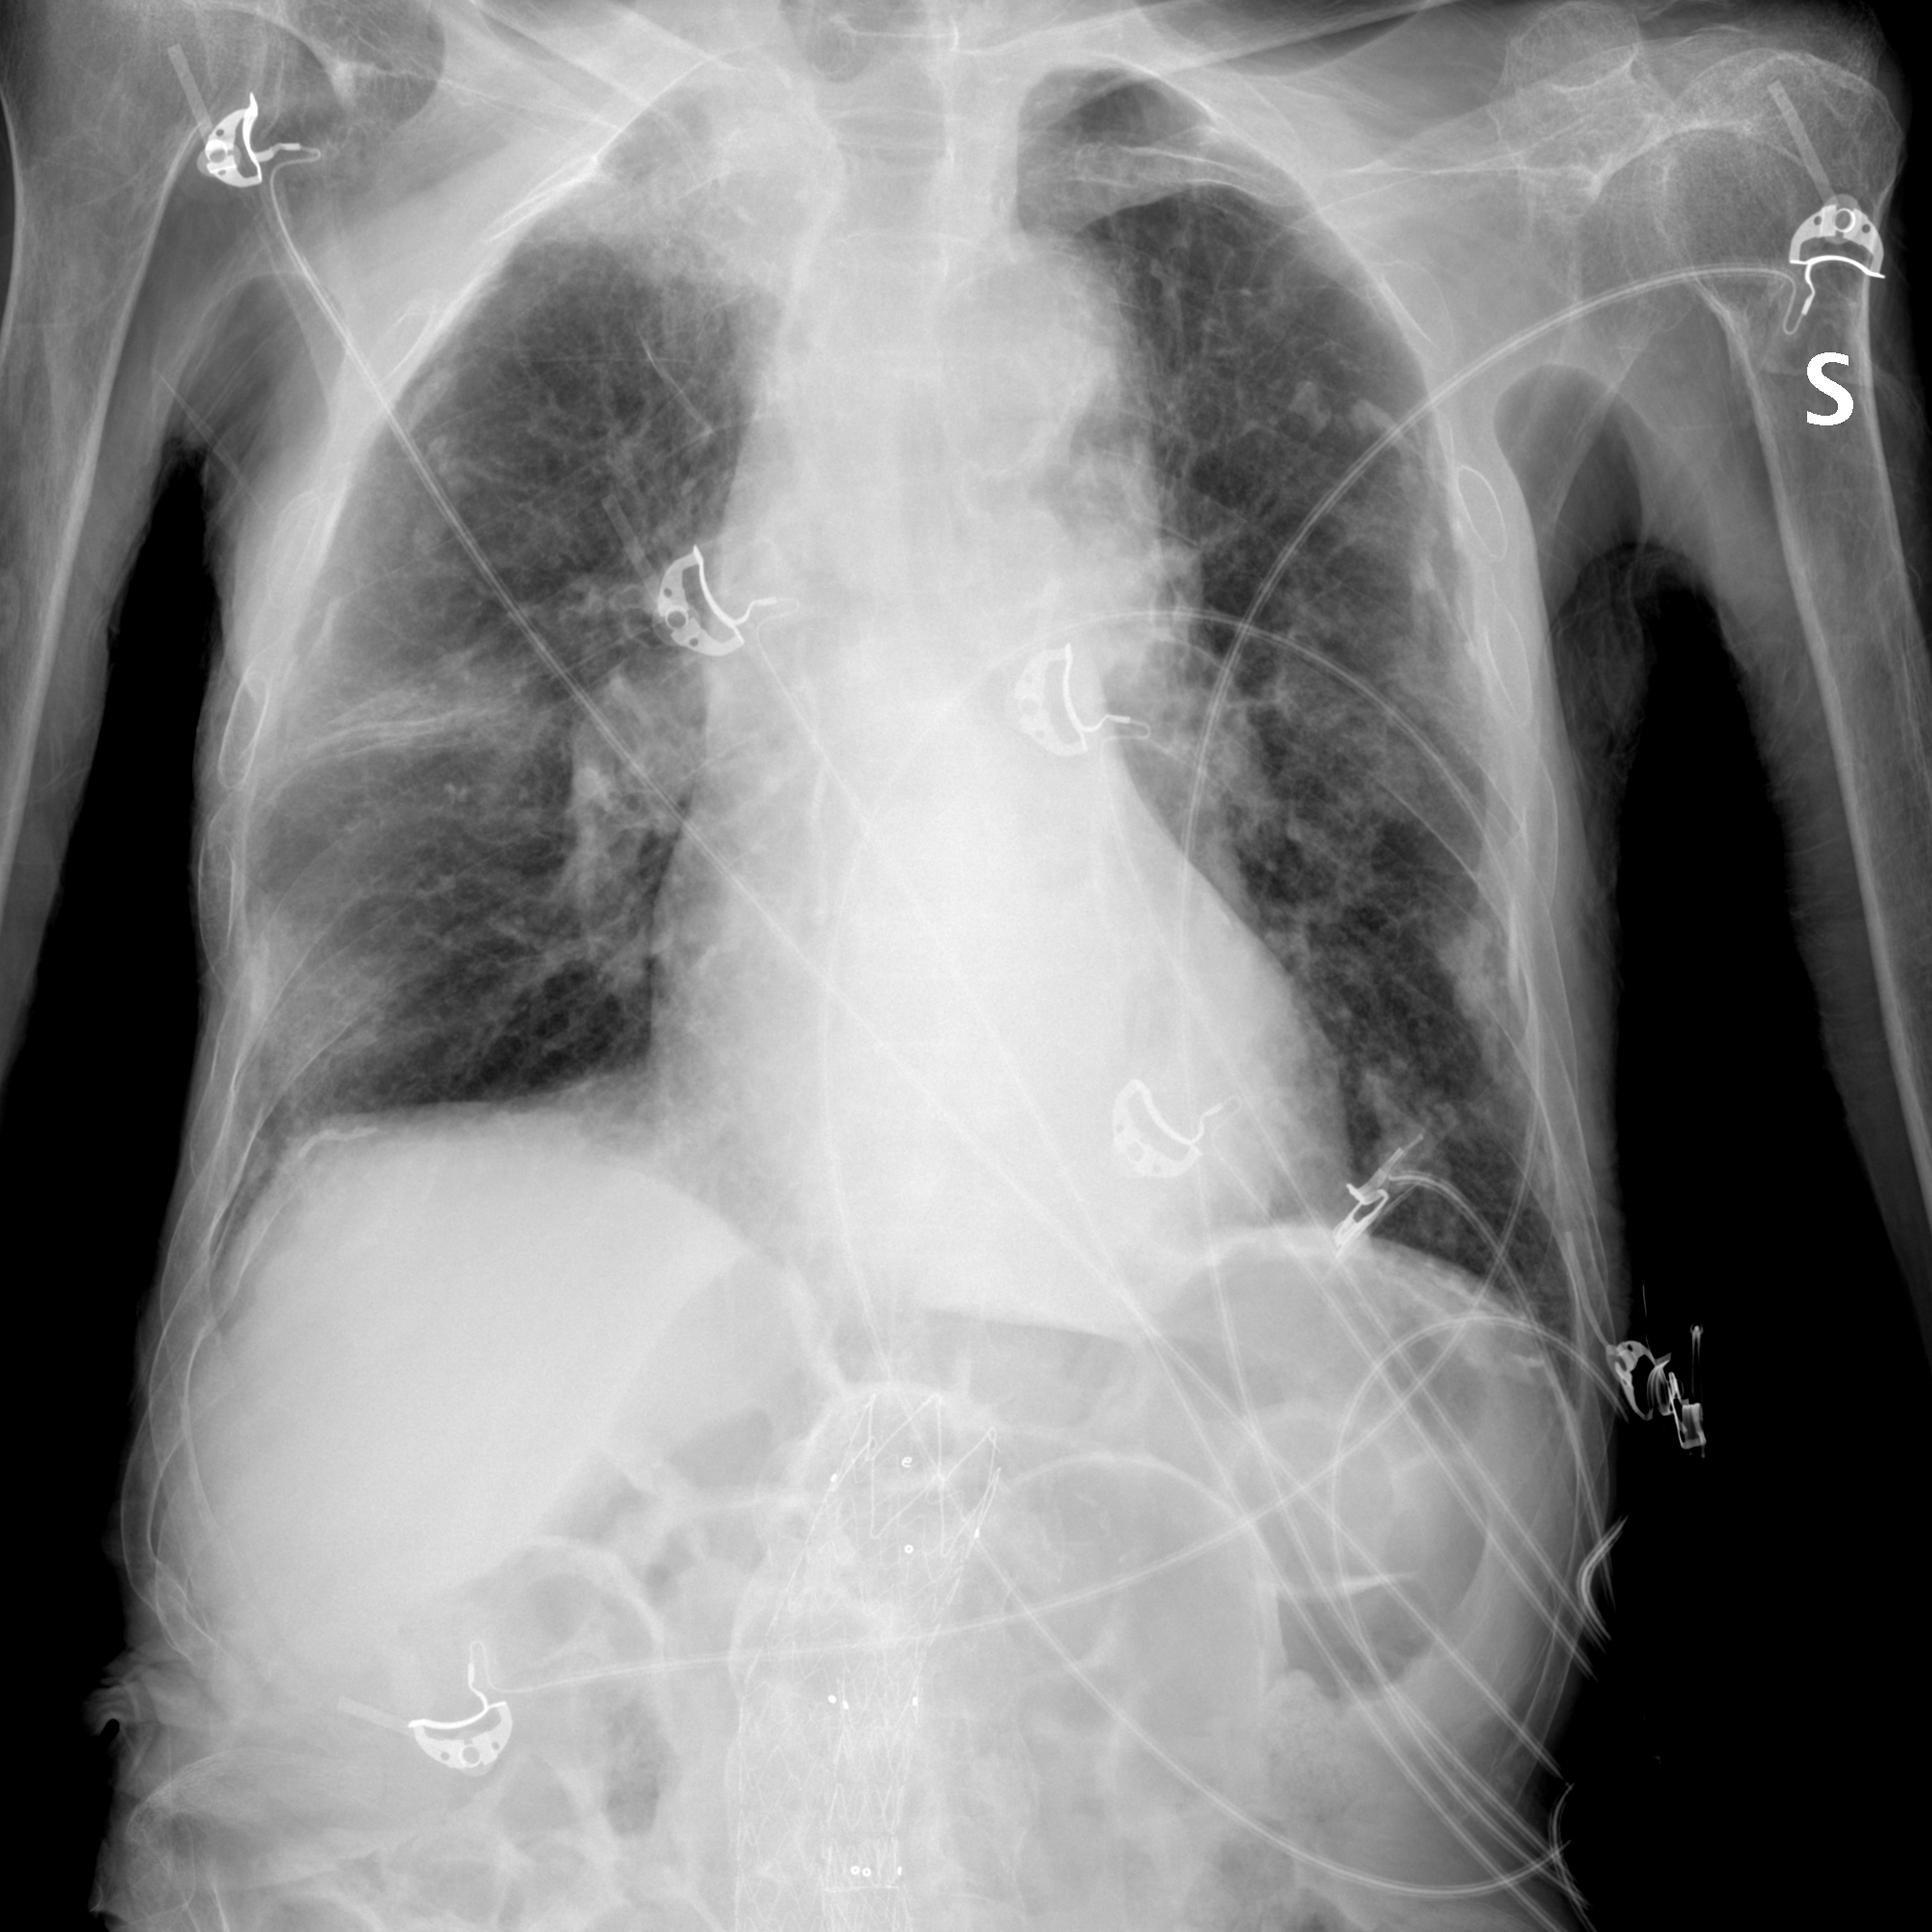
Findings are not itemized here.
Chest radiograph, AP (anteroposterior) view.
LABORATORY (SARS-CoV-2, nasopharyngeal swab):
Positive (virus detected).